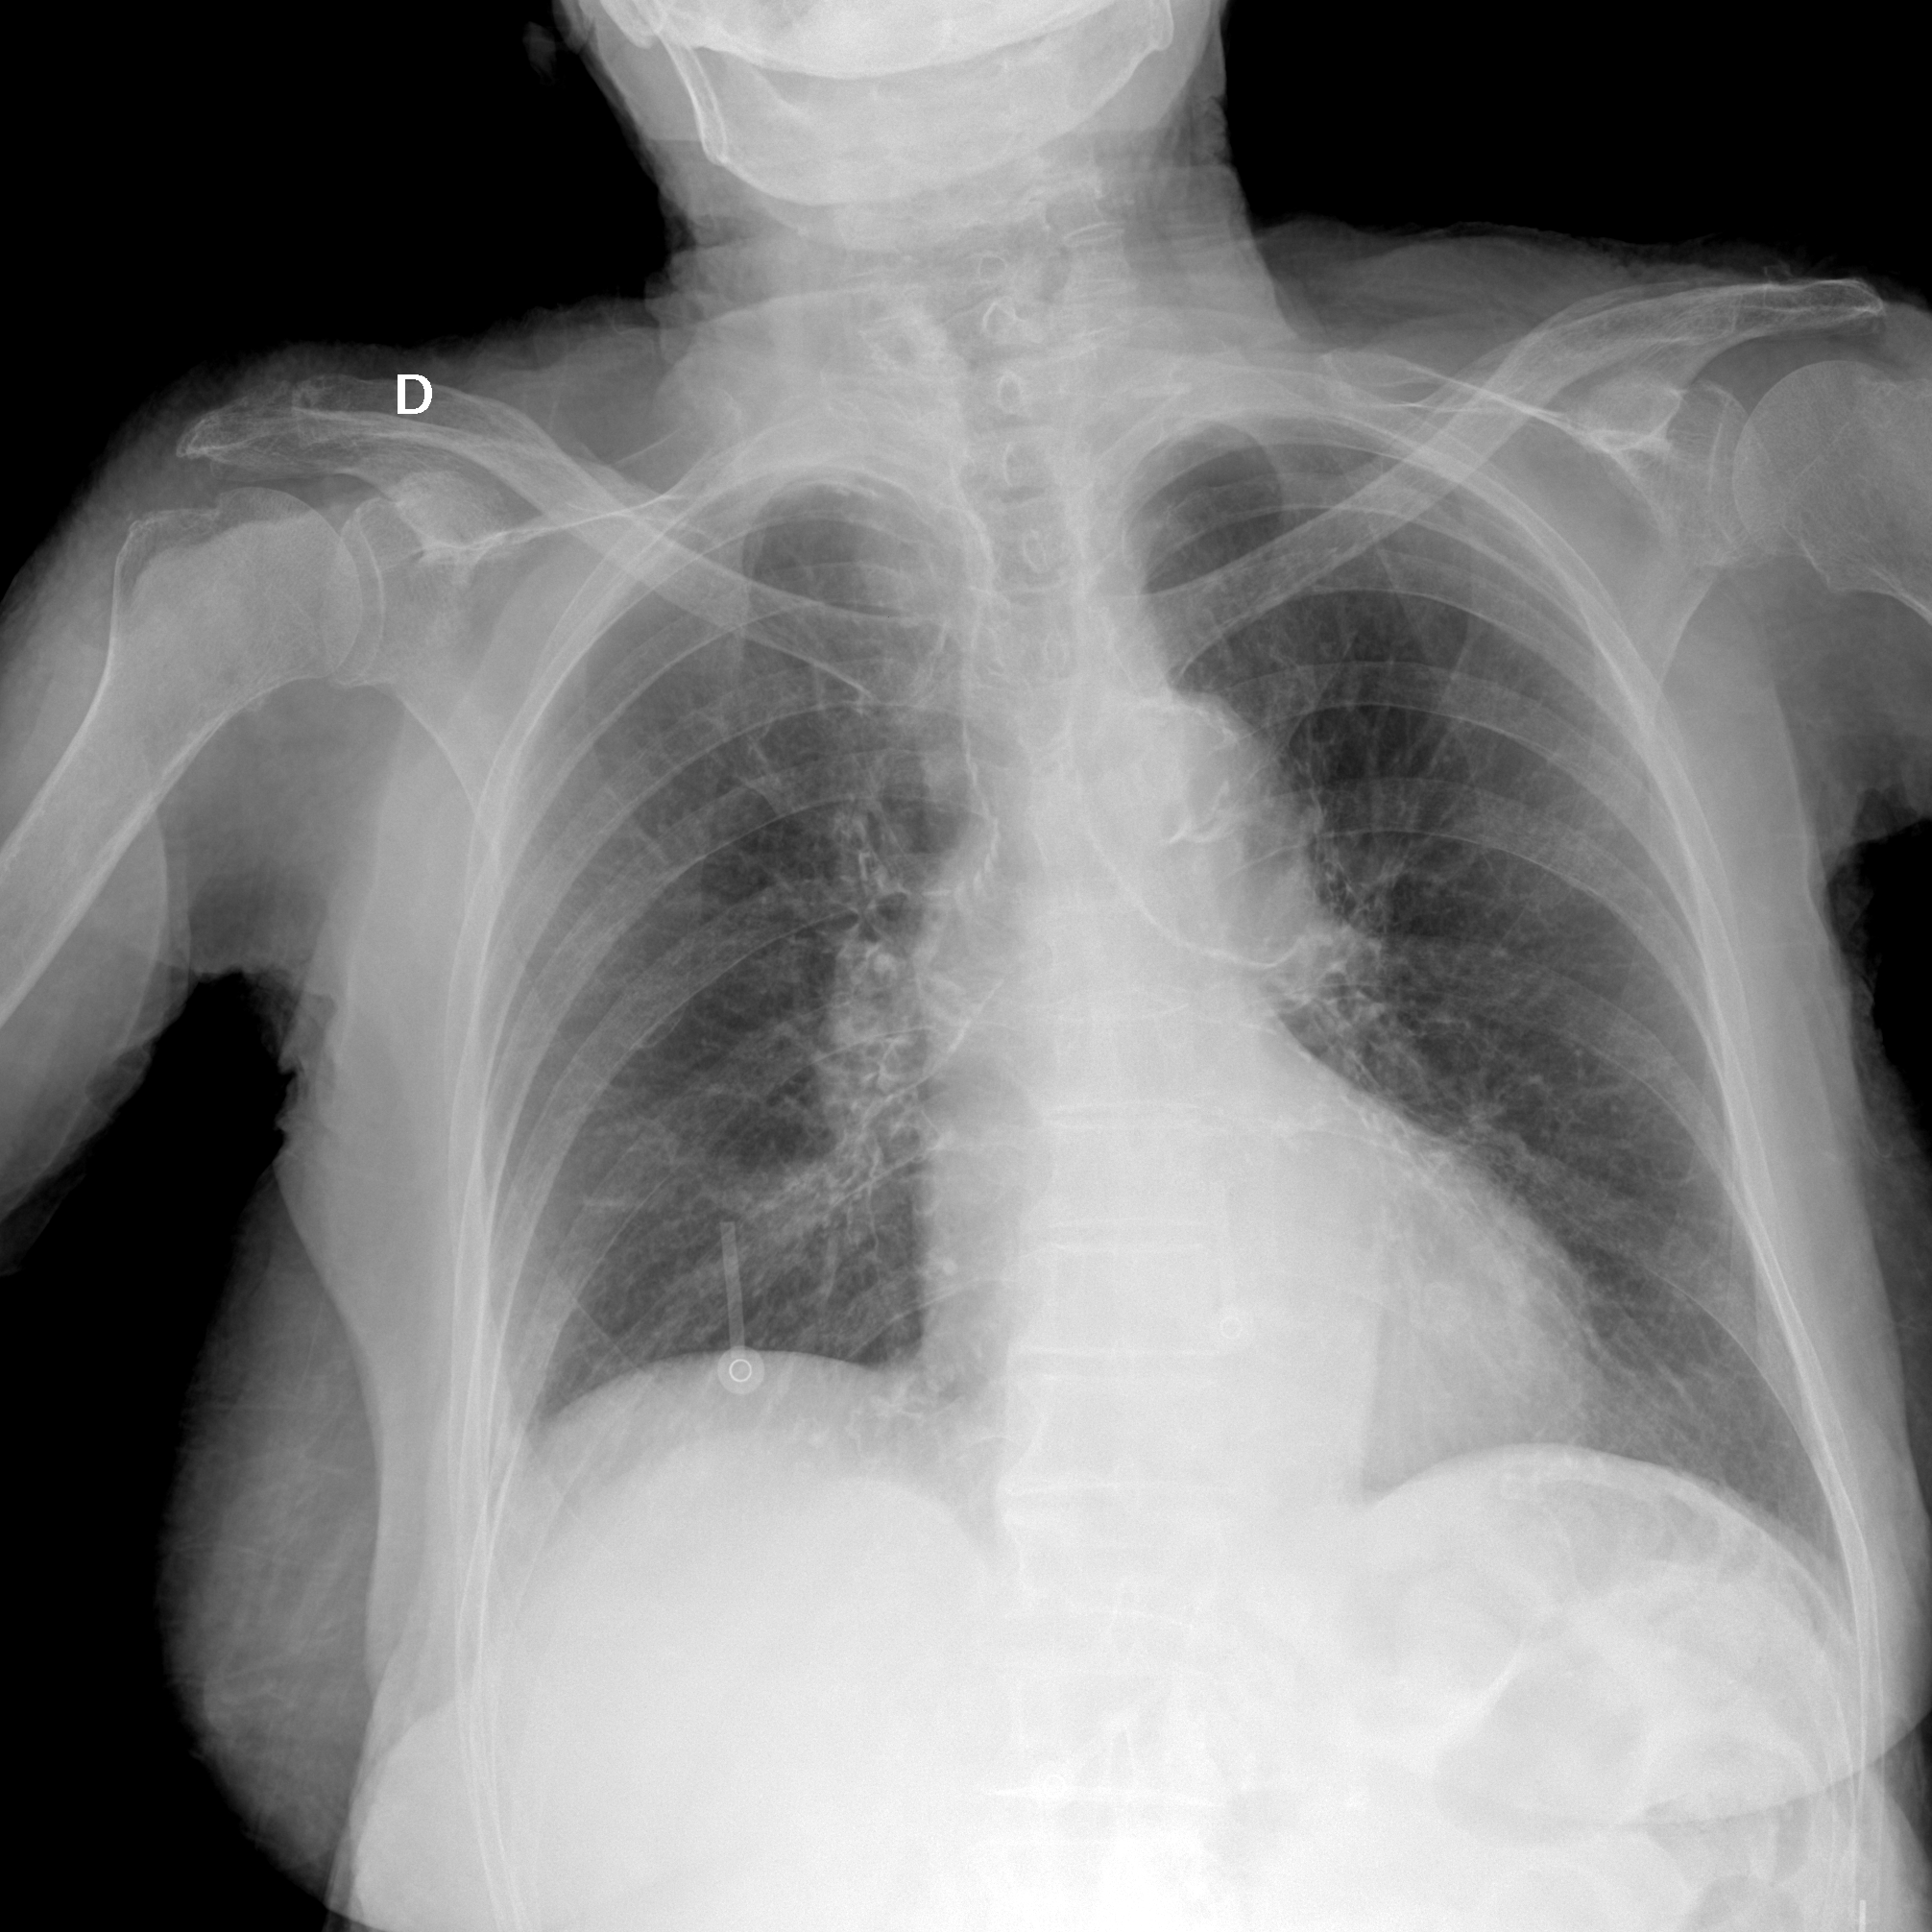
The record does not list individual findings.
Study: chest radiograph
View: anteroposterior (AP)
SARS-CoV-2 swab result: negative (virus not detected)
Finding label: no apparent lung abnormality